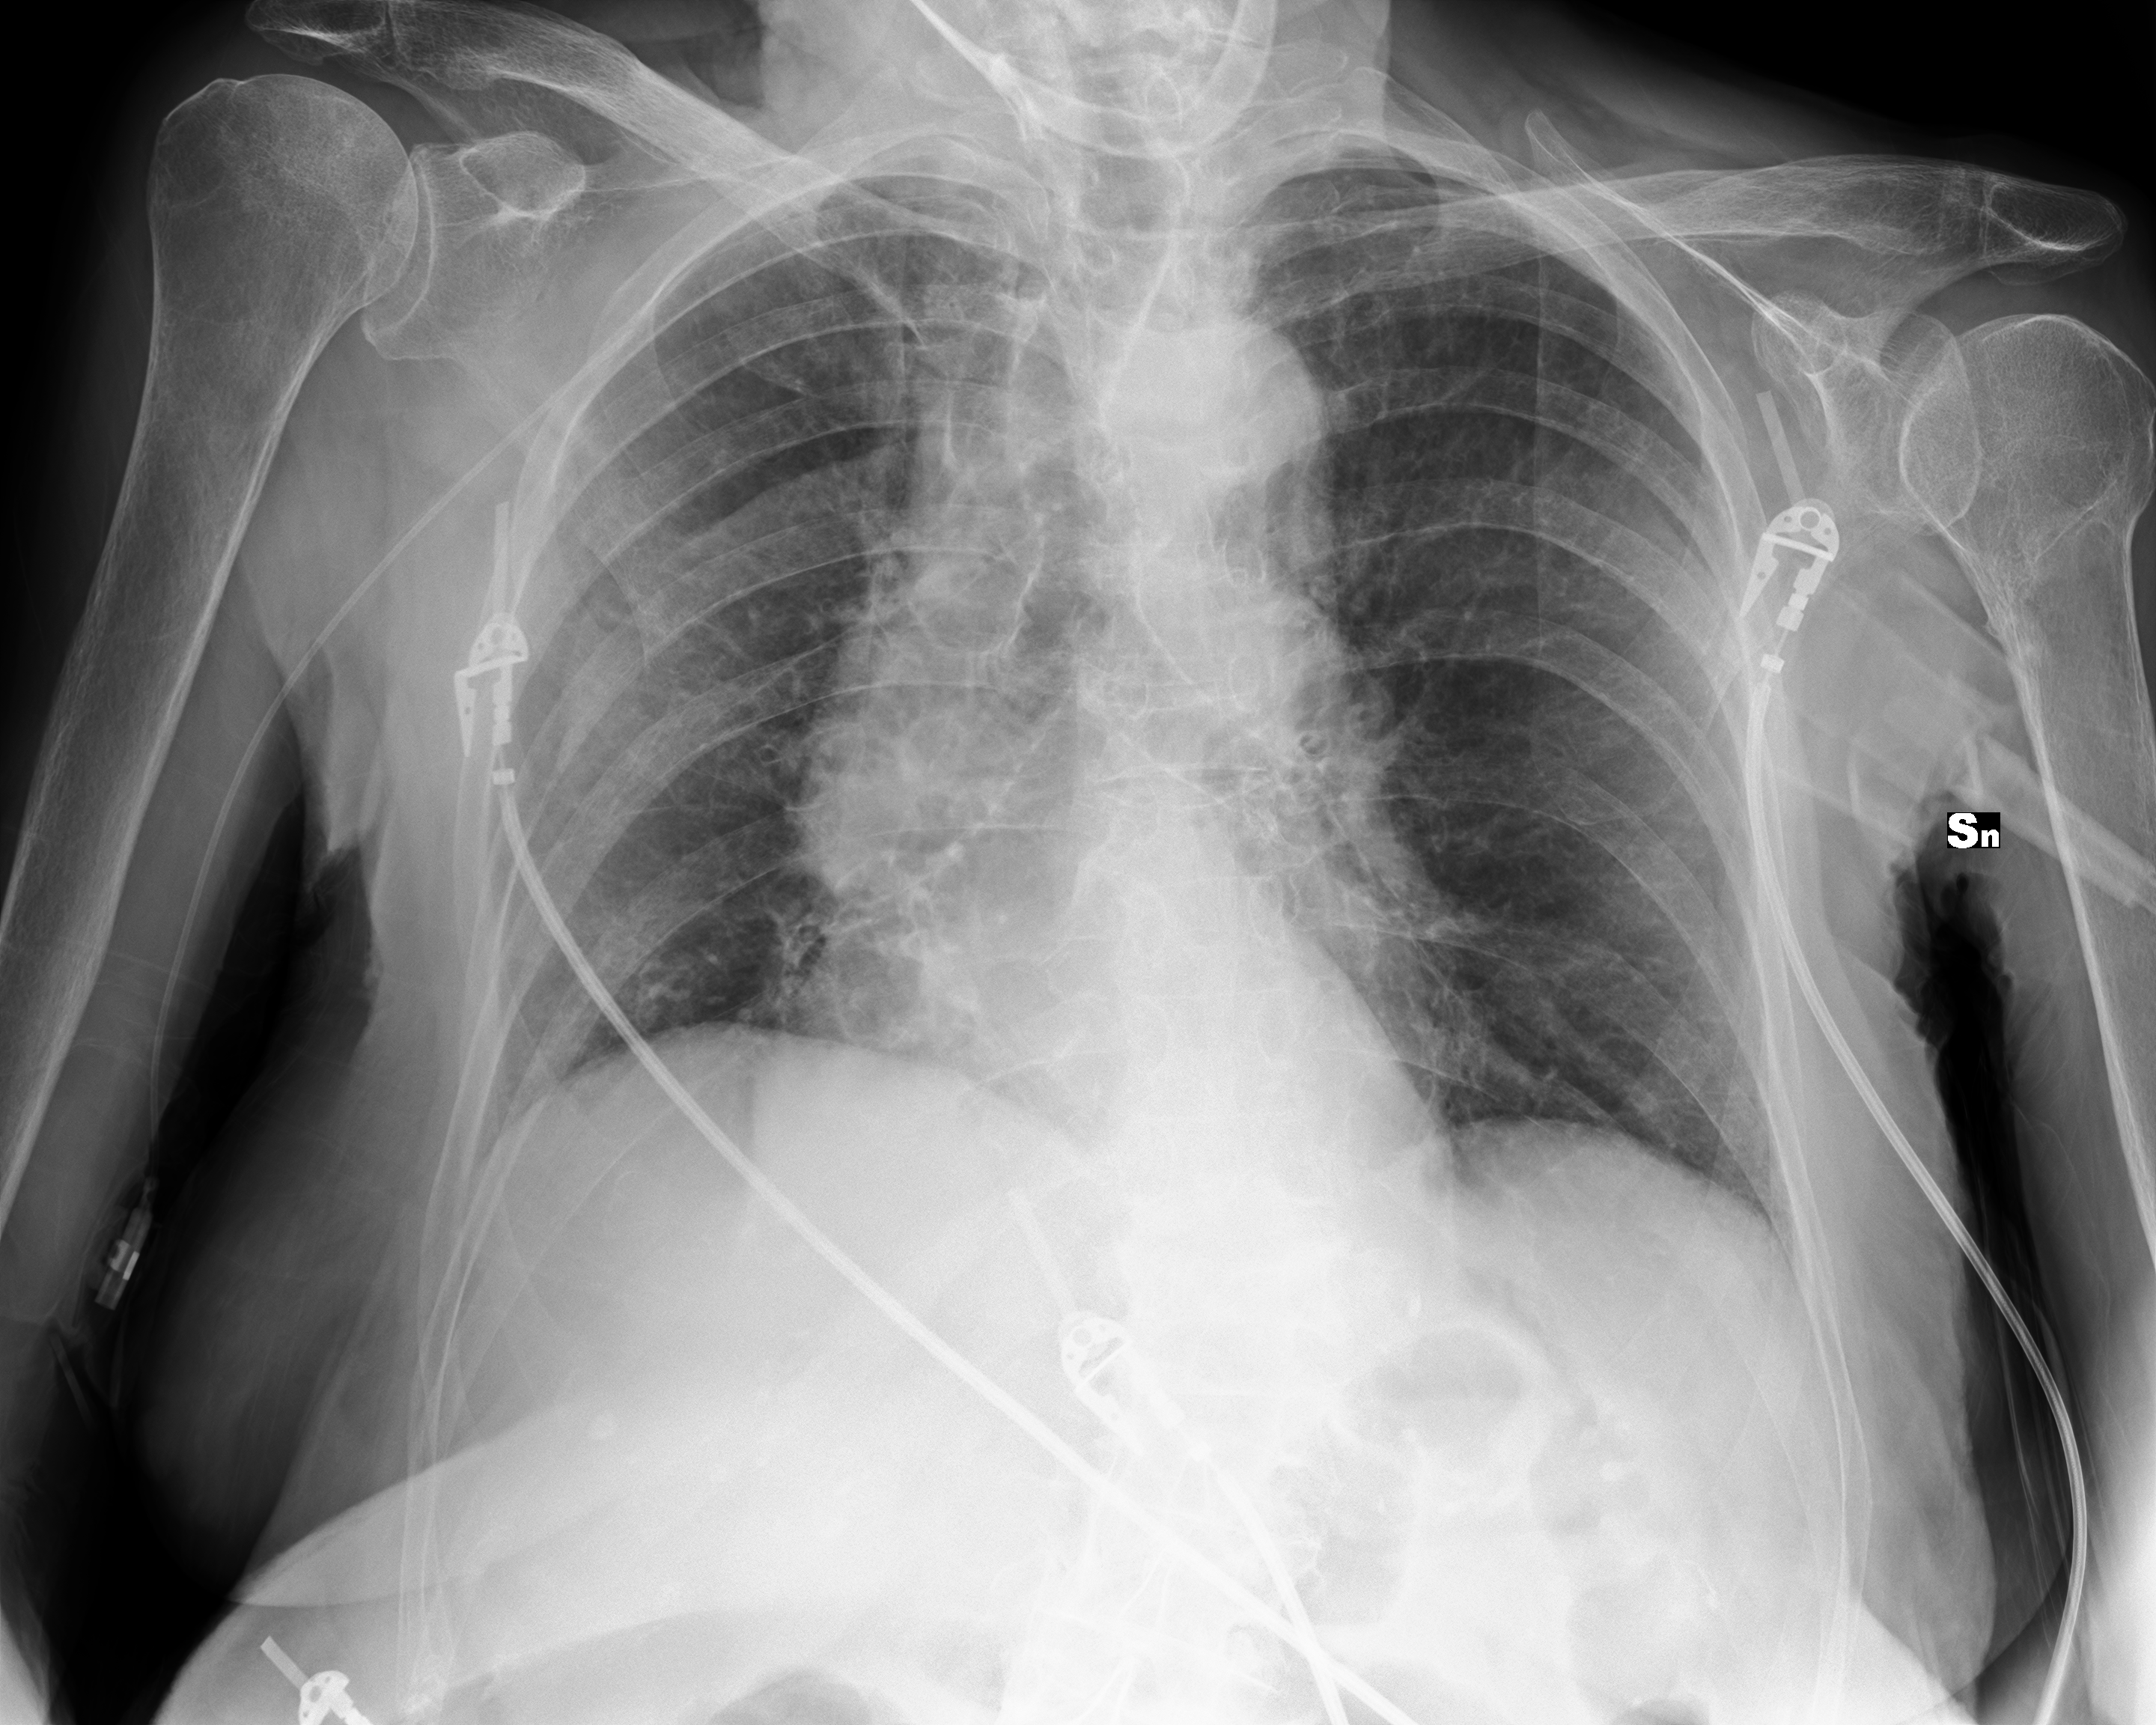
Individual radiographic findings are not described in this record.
Examination: CXR
COVID-19 swab: positive (virus detected)